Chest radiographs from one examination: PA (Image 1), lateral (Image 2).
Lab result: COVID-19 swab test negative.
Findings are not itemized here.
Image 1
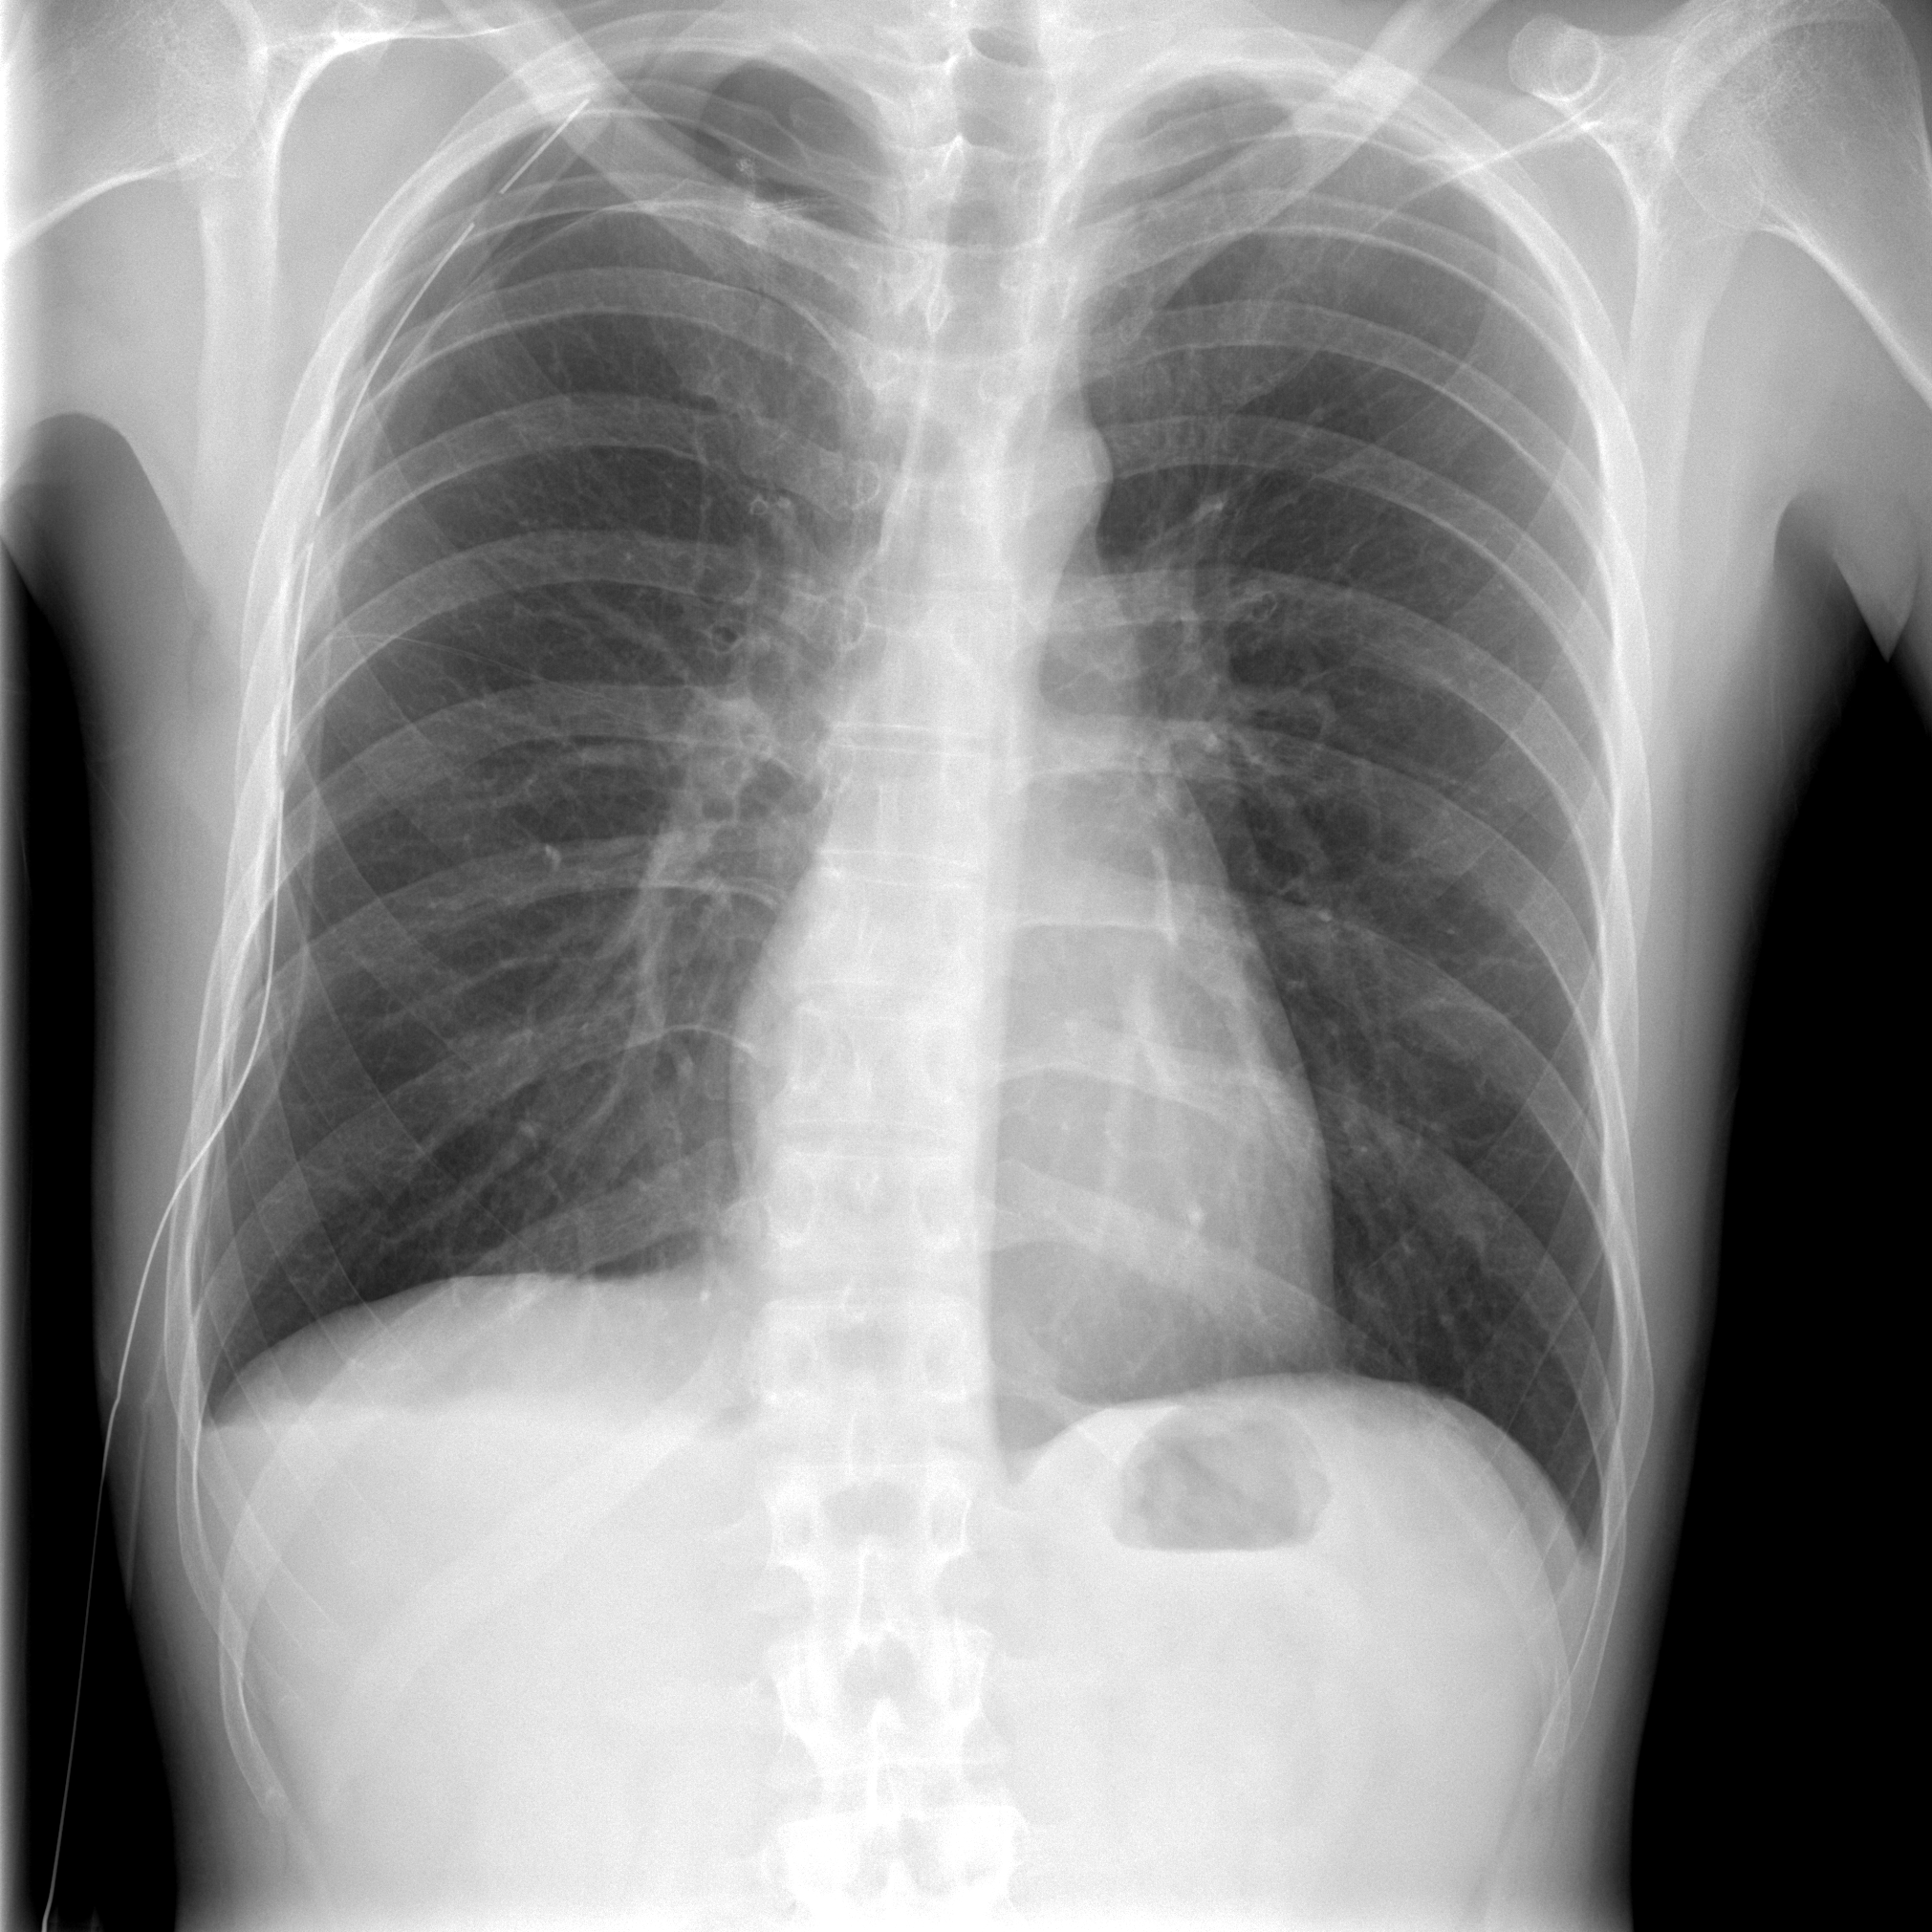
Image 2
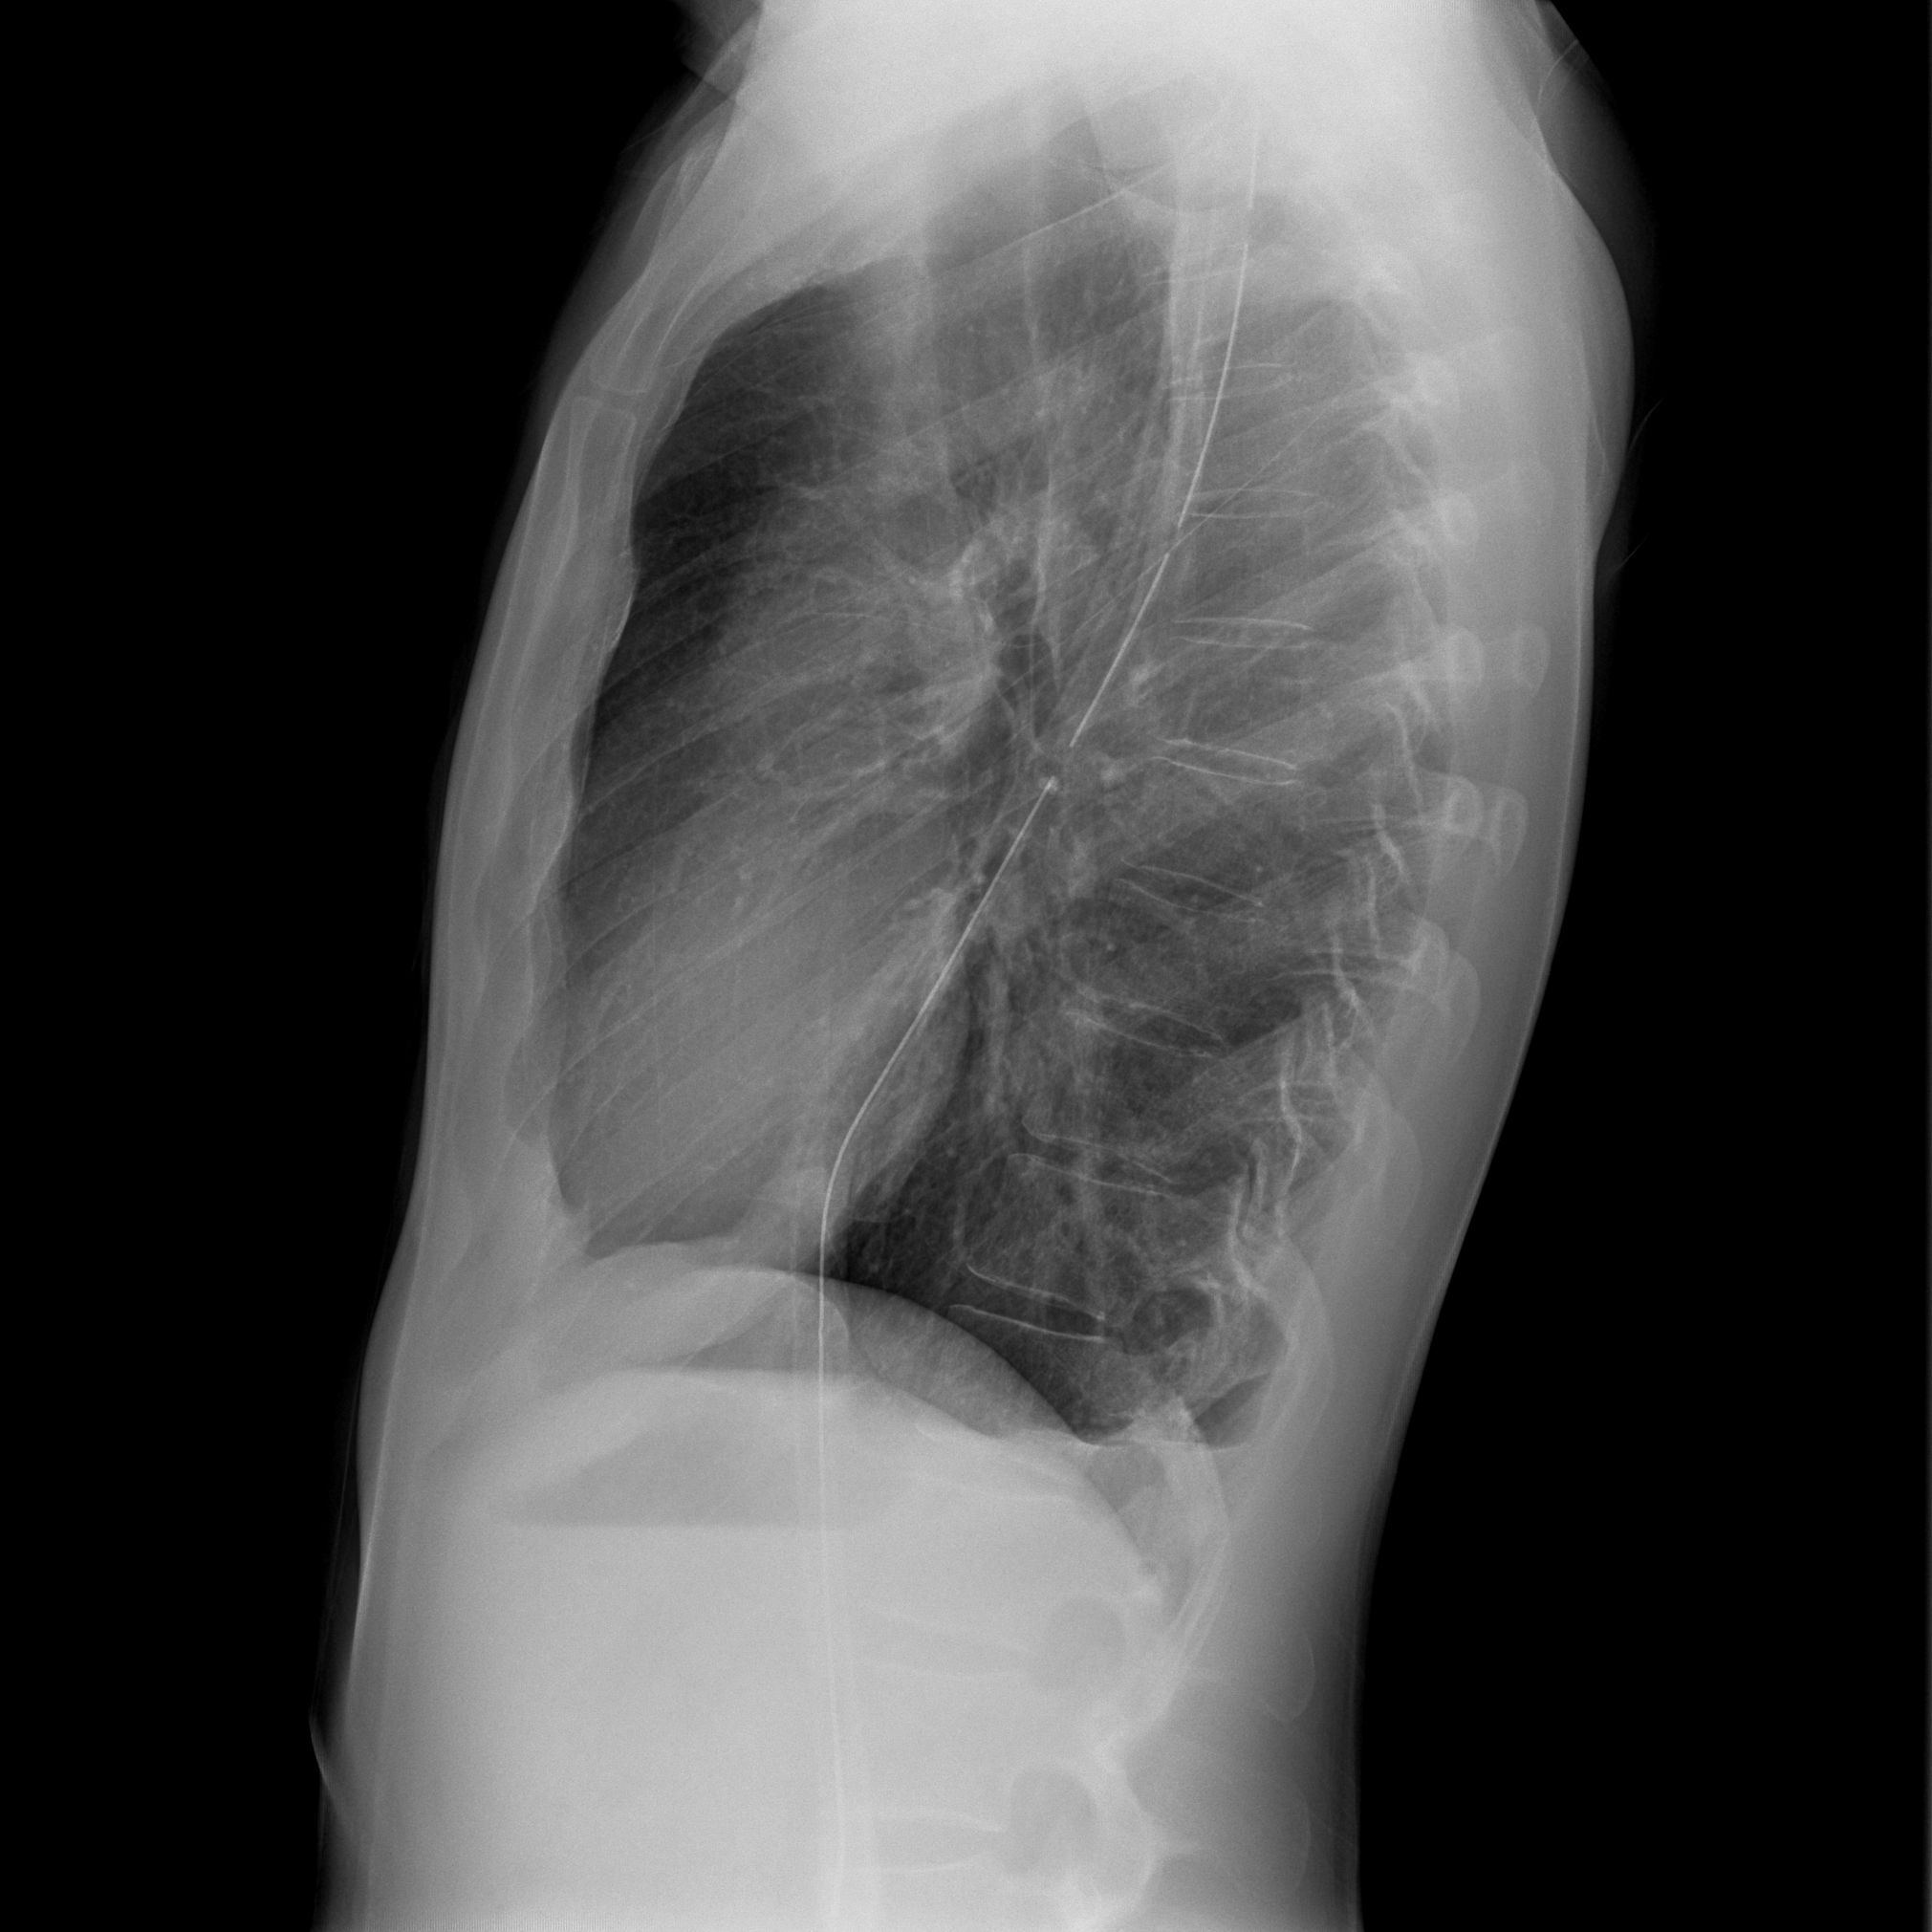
Finding label: abnormal finding present